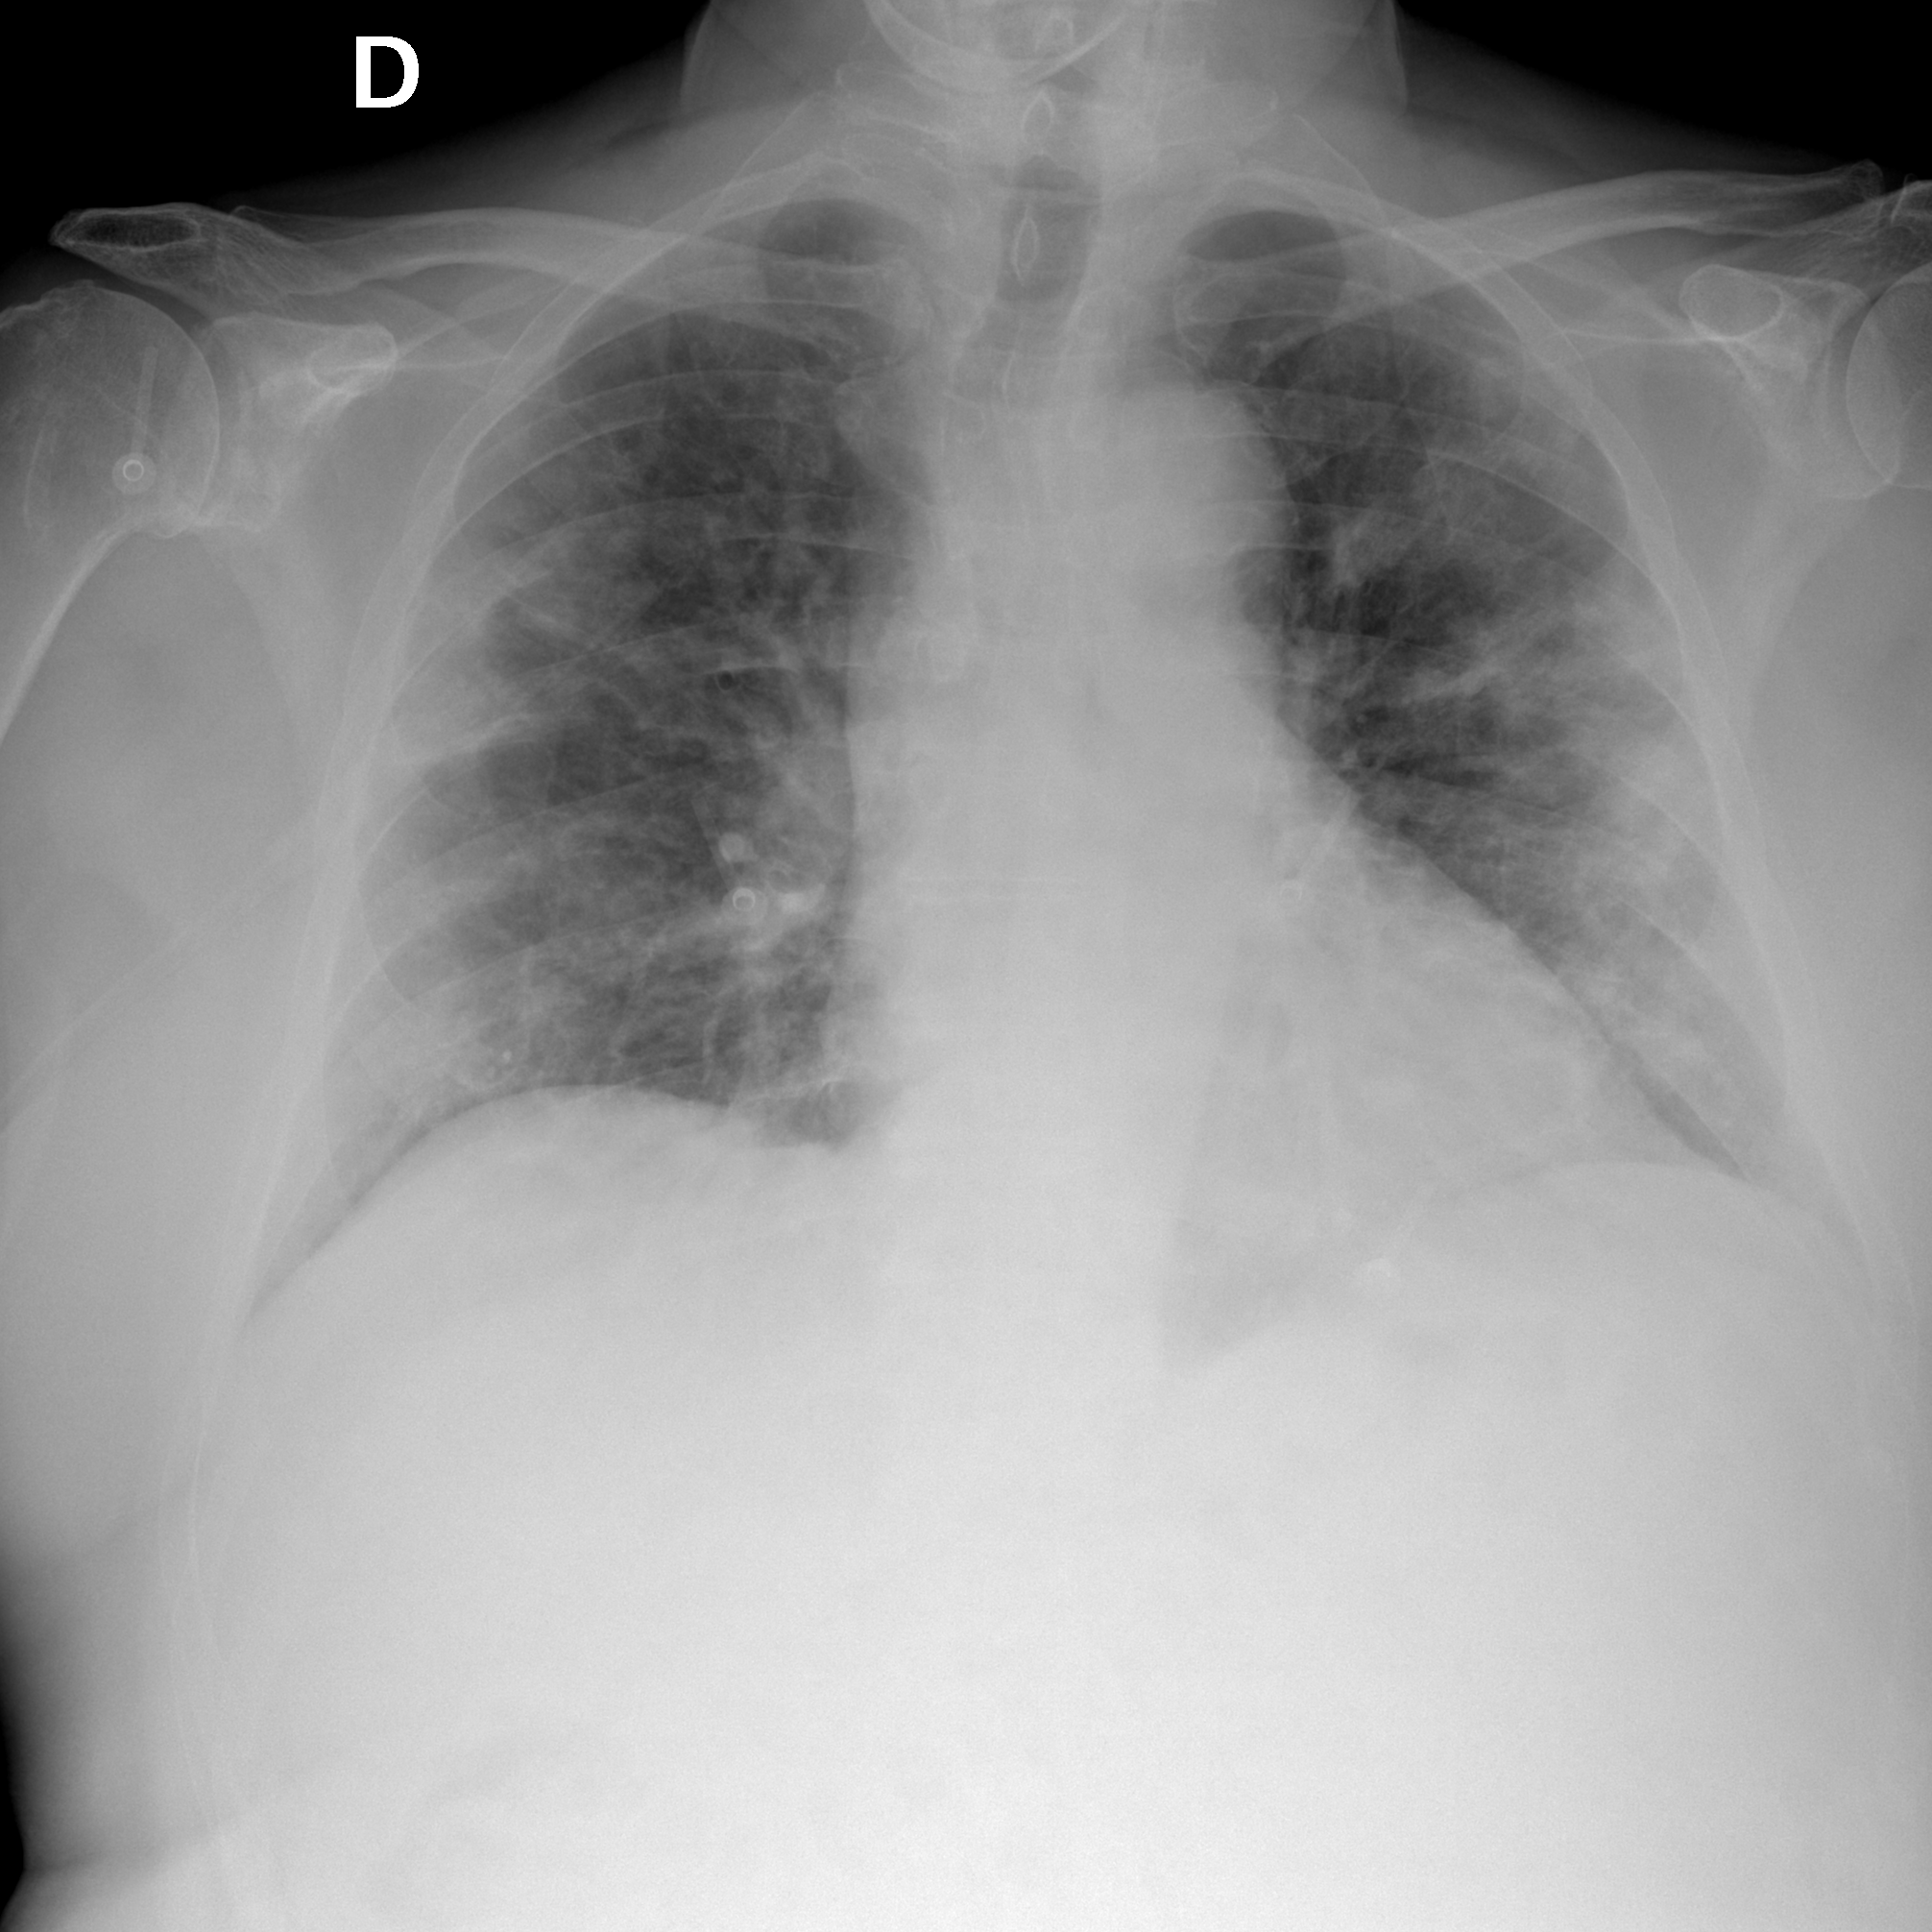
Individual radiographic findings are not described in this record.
Plain film of the chest, anteroposterior (AP) view.
Laboratory testing of a nasopharyngeal swab was positive for SARS-CoV-2.